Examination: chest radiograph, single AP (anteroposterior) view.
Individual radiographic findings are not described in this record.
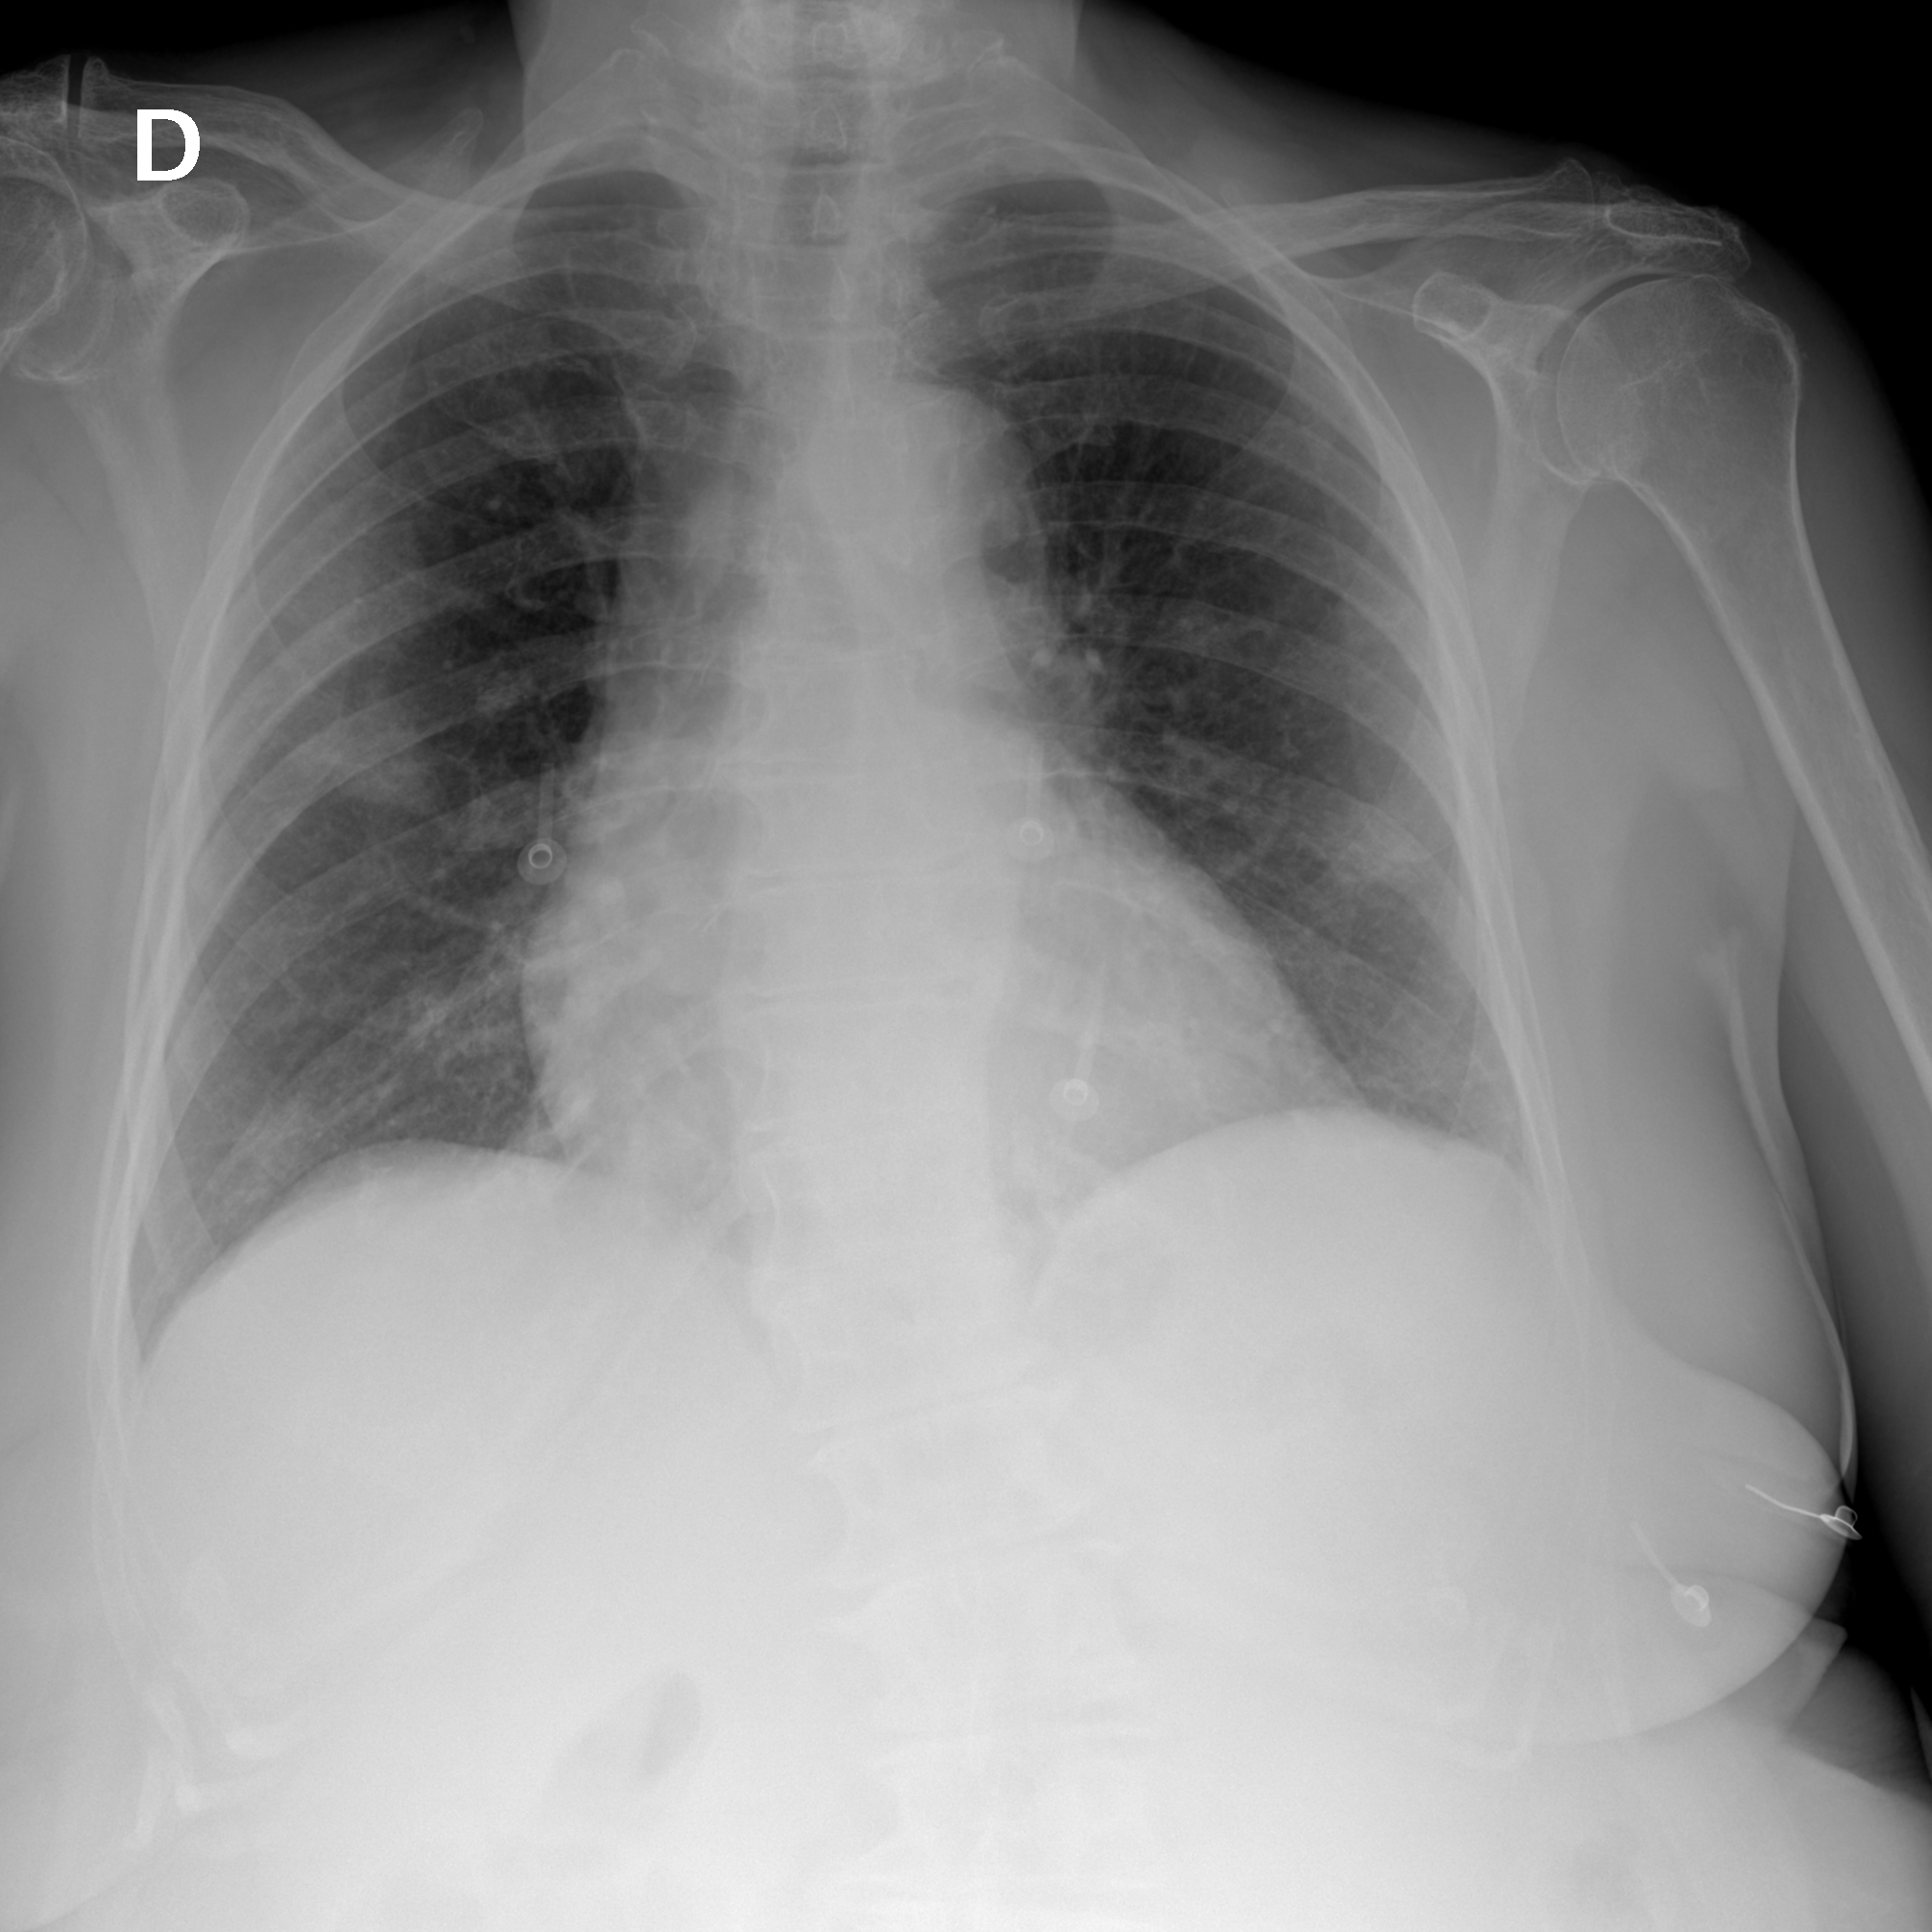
{"sars_cov_2_swab": "positive"}